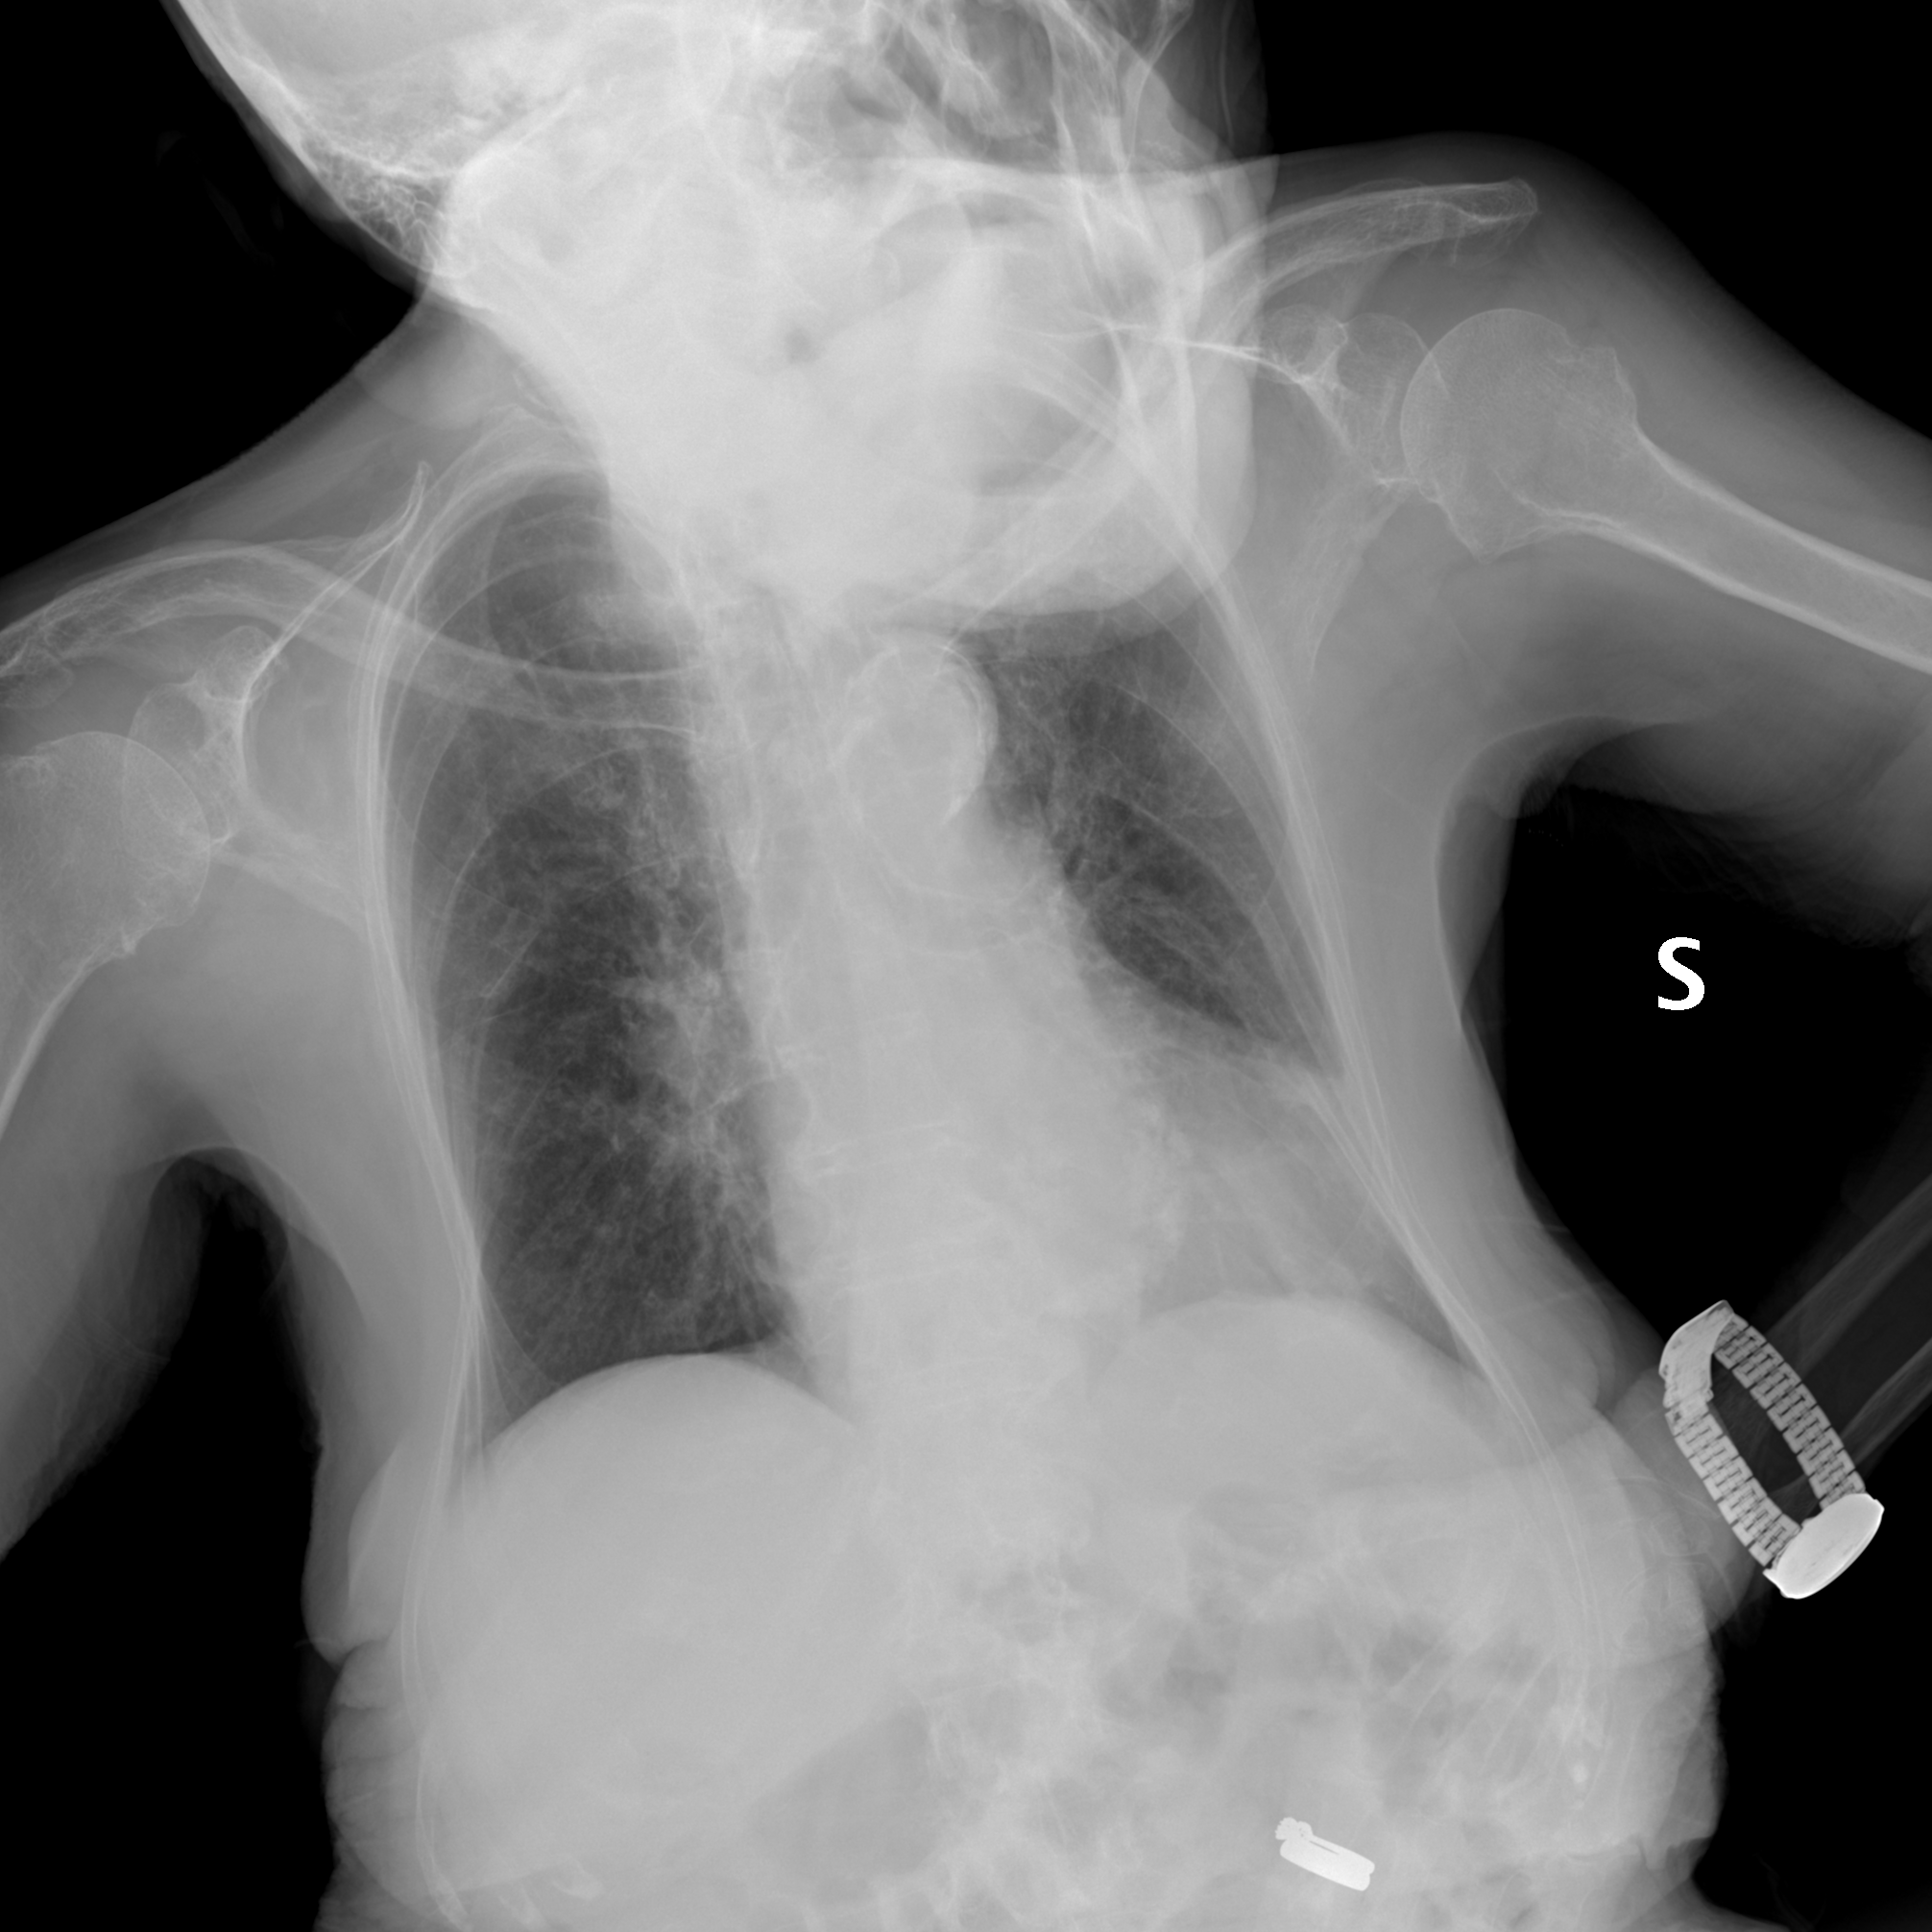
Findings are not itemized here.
Chest X-ray, AP projection.
Laboratory testing of a nasopharyngeal swab was positive for SARS-CoV-2.